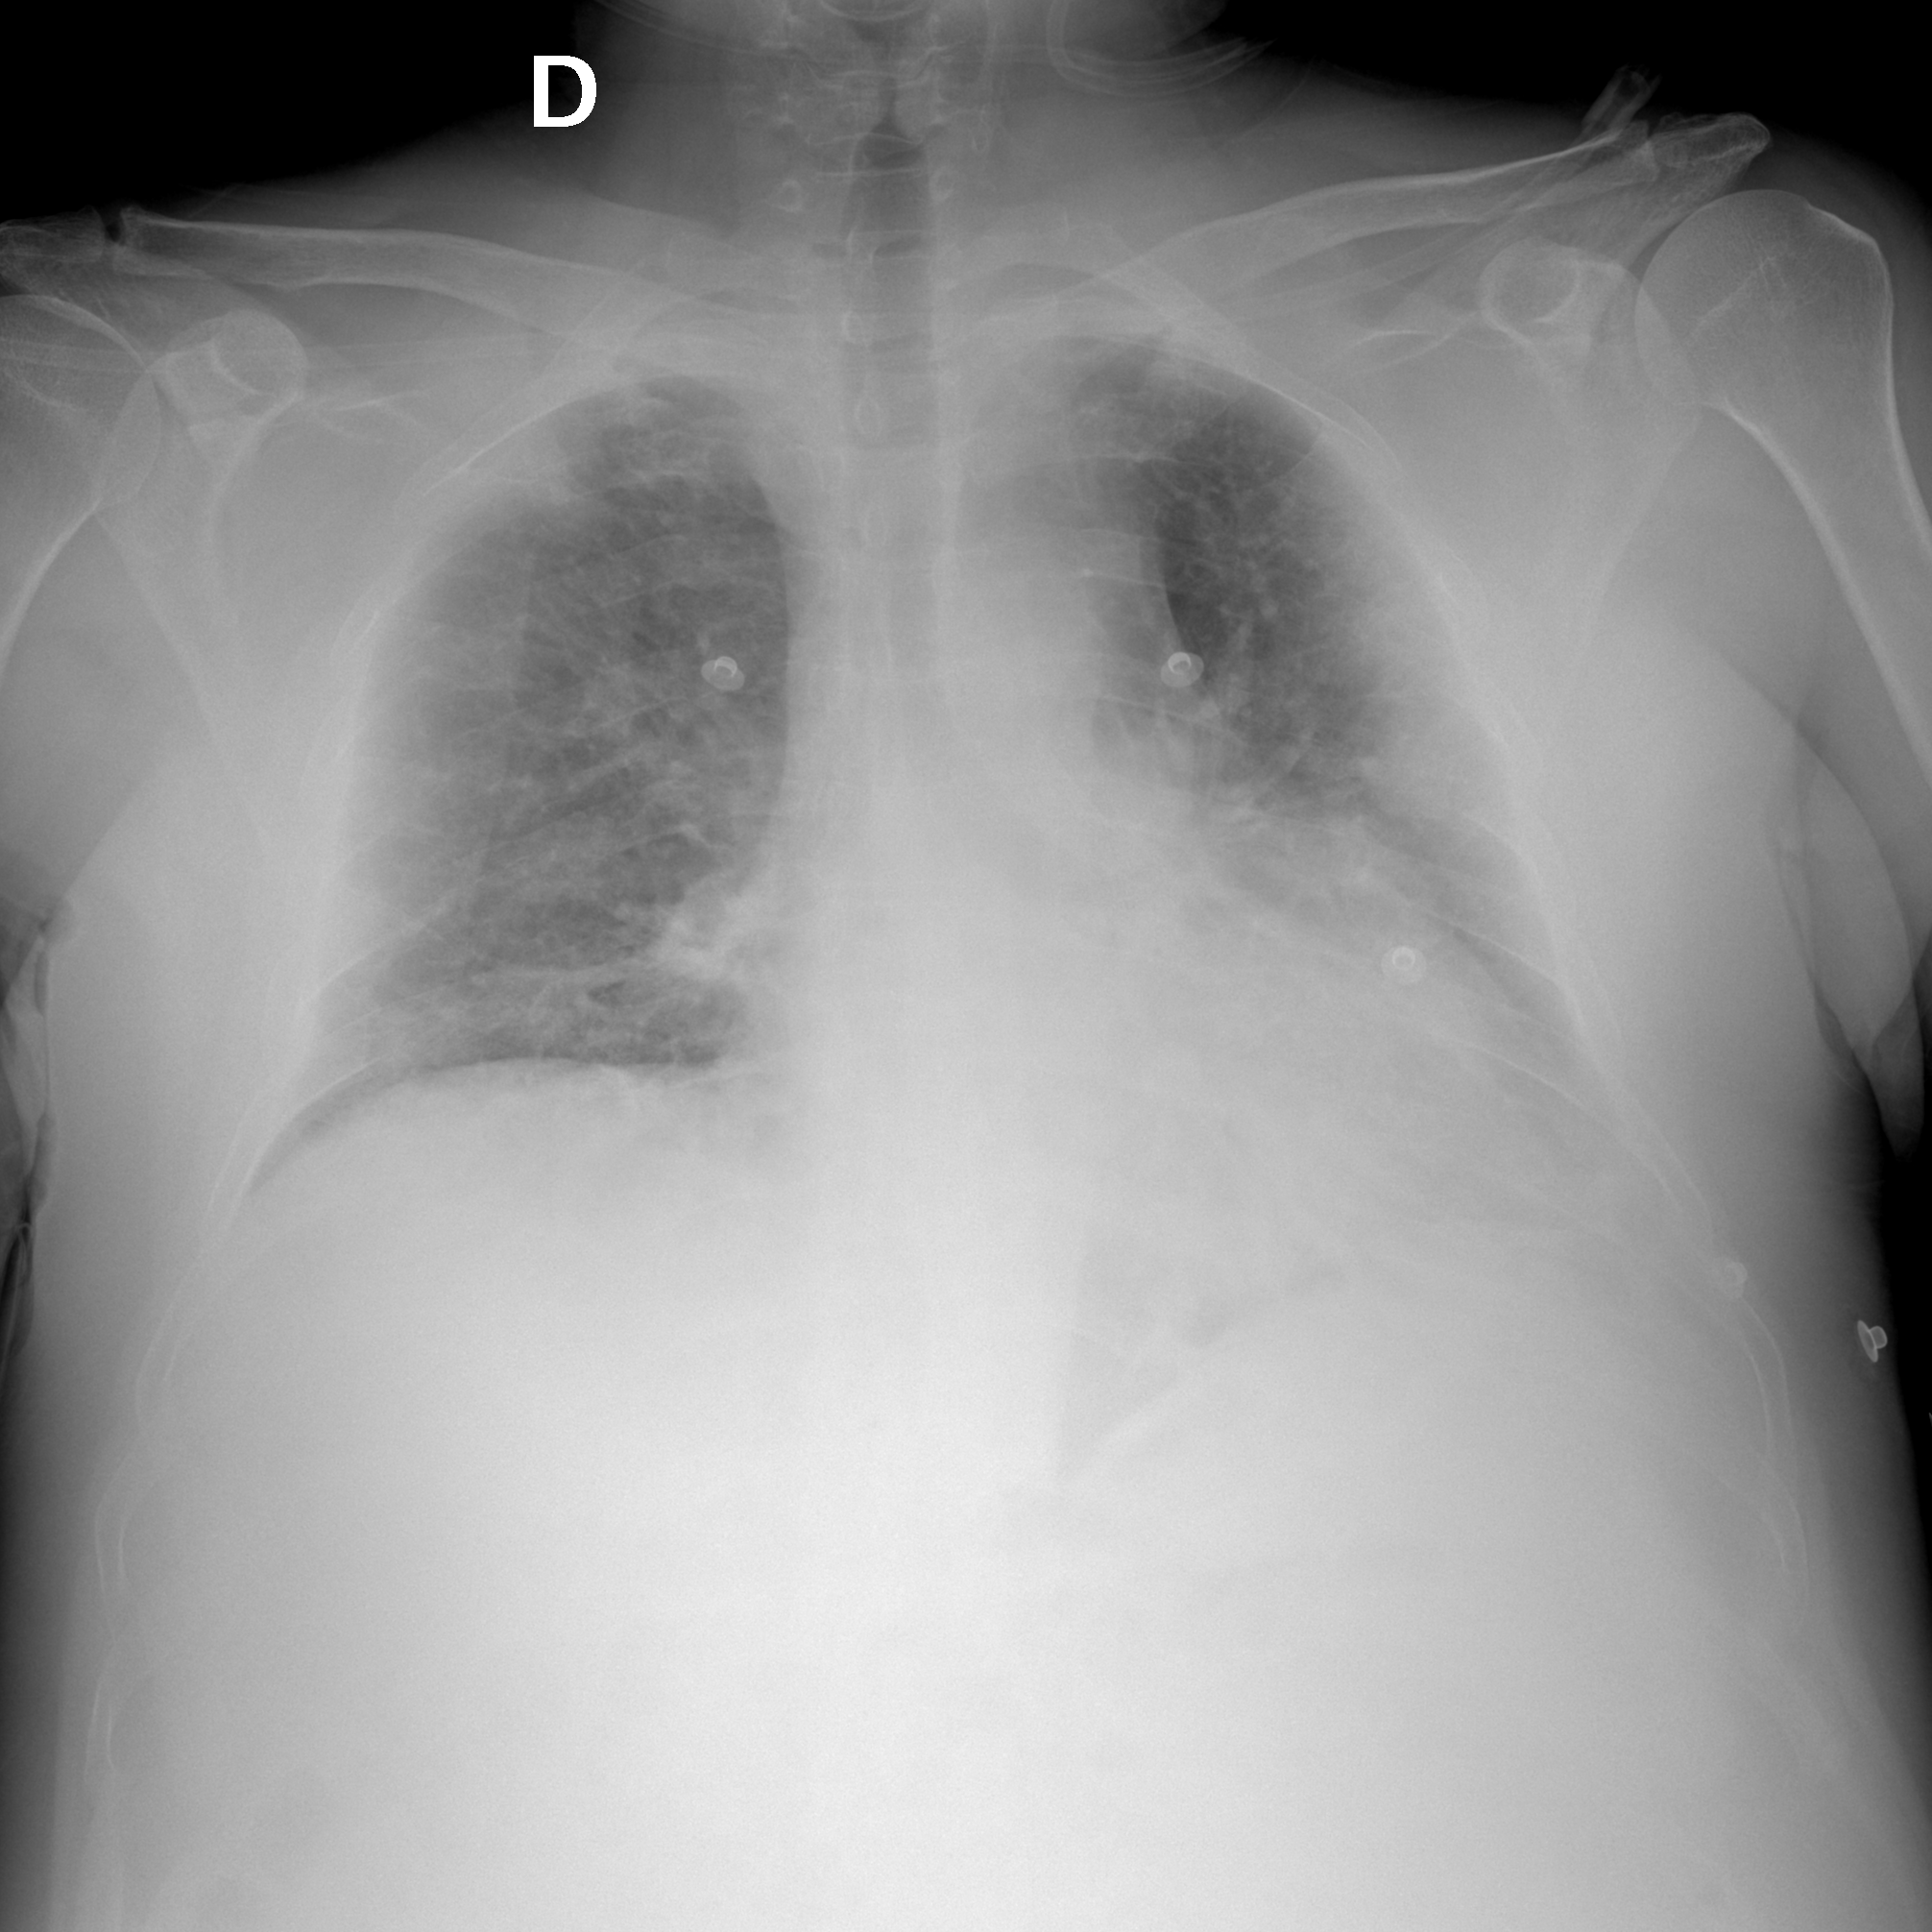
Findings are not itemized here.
This is a chest radiograph in the AP (anteroposterior) projection.
A nasopharyngeal swab confirmed SARS-CoV-2 infection in this patient.